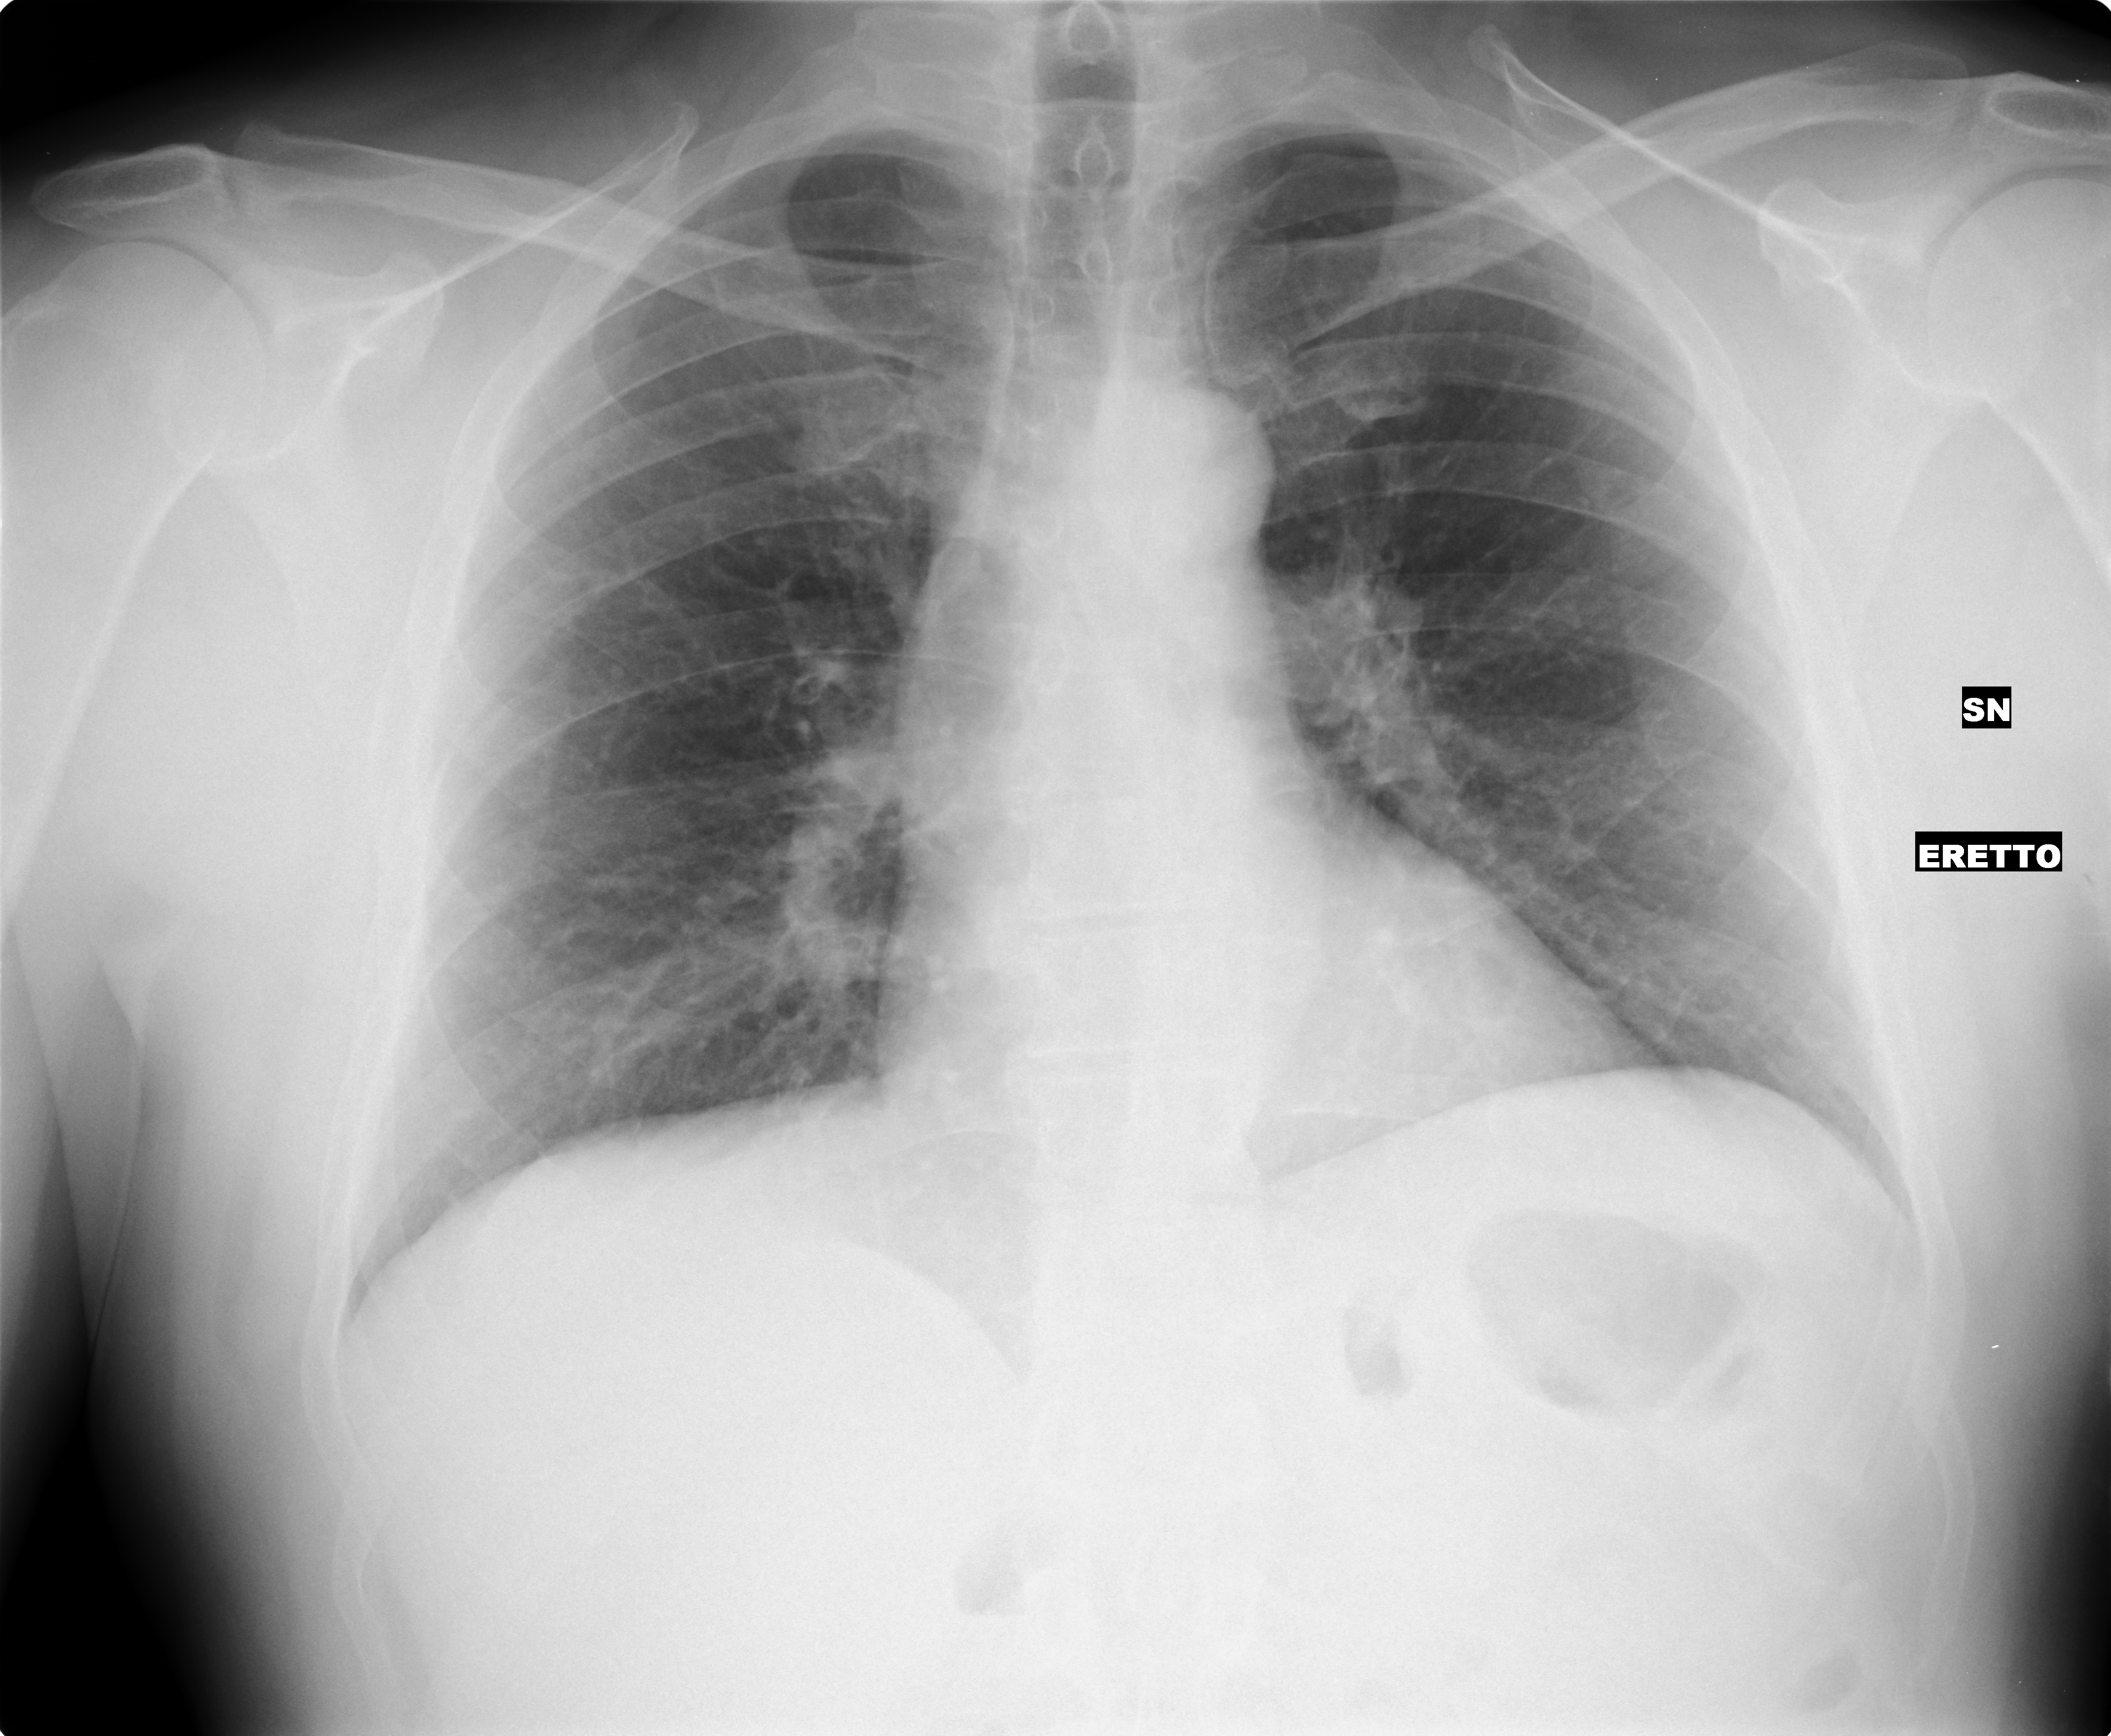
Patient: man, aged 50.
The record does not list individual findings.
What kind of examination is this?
Examination: chest radiograph.
The nasopharyngeal swab was negative for SARS-CoV-2.
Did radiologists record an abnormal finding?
No. Review by radiologists found no apparent lung pathology.